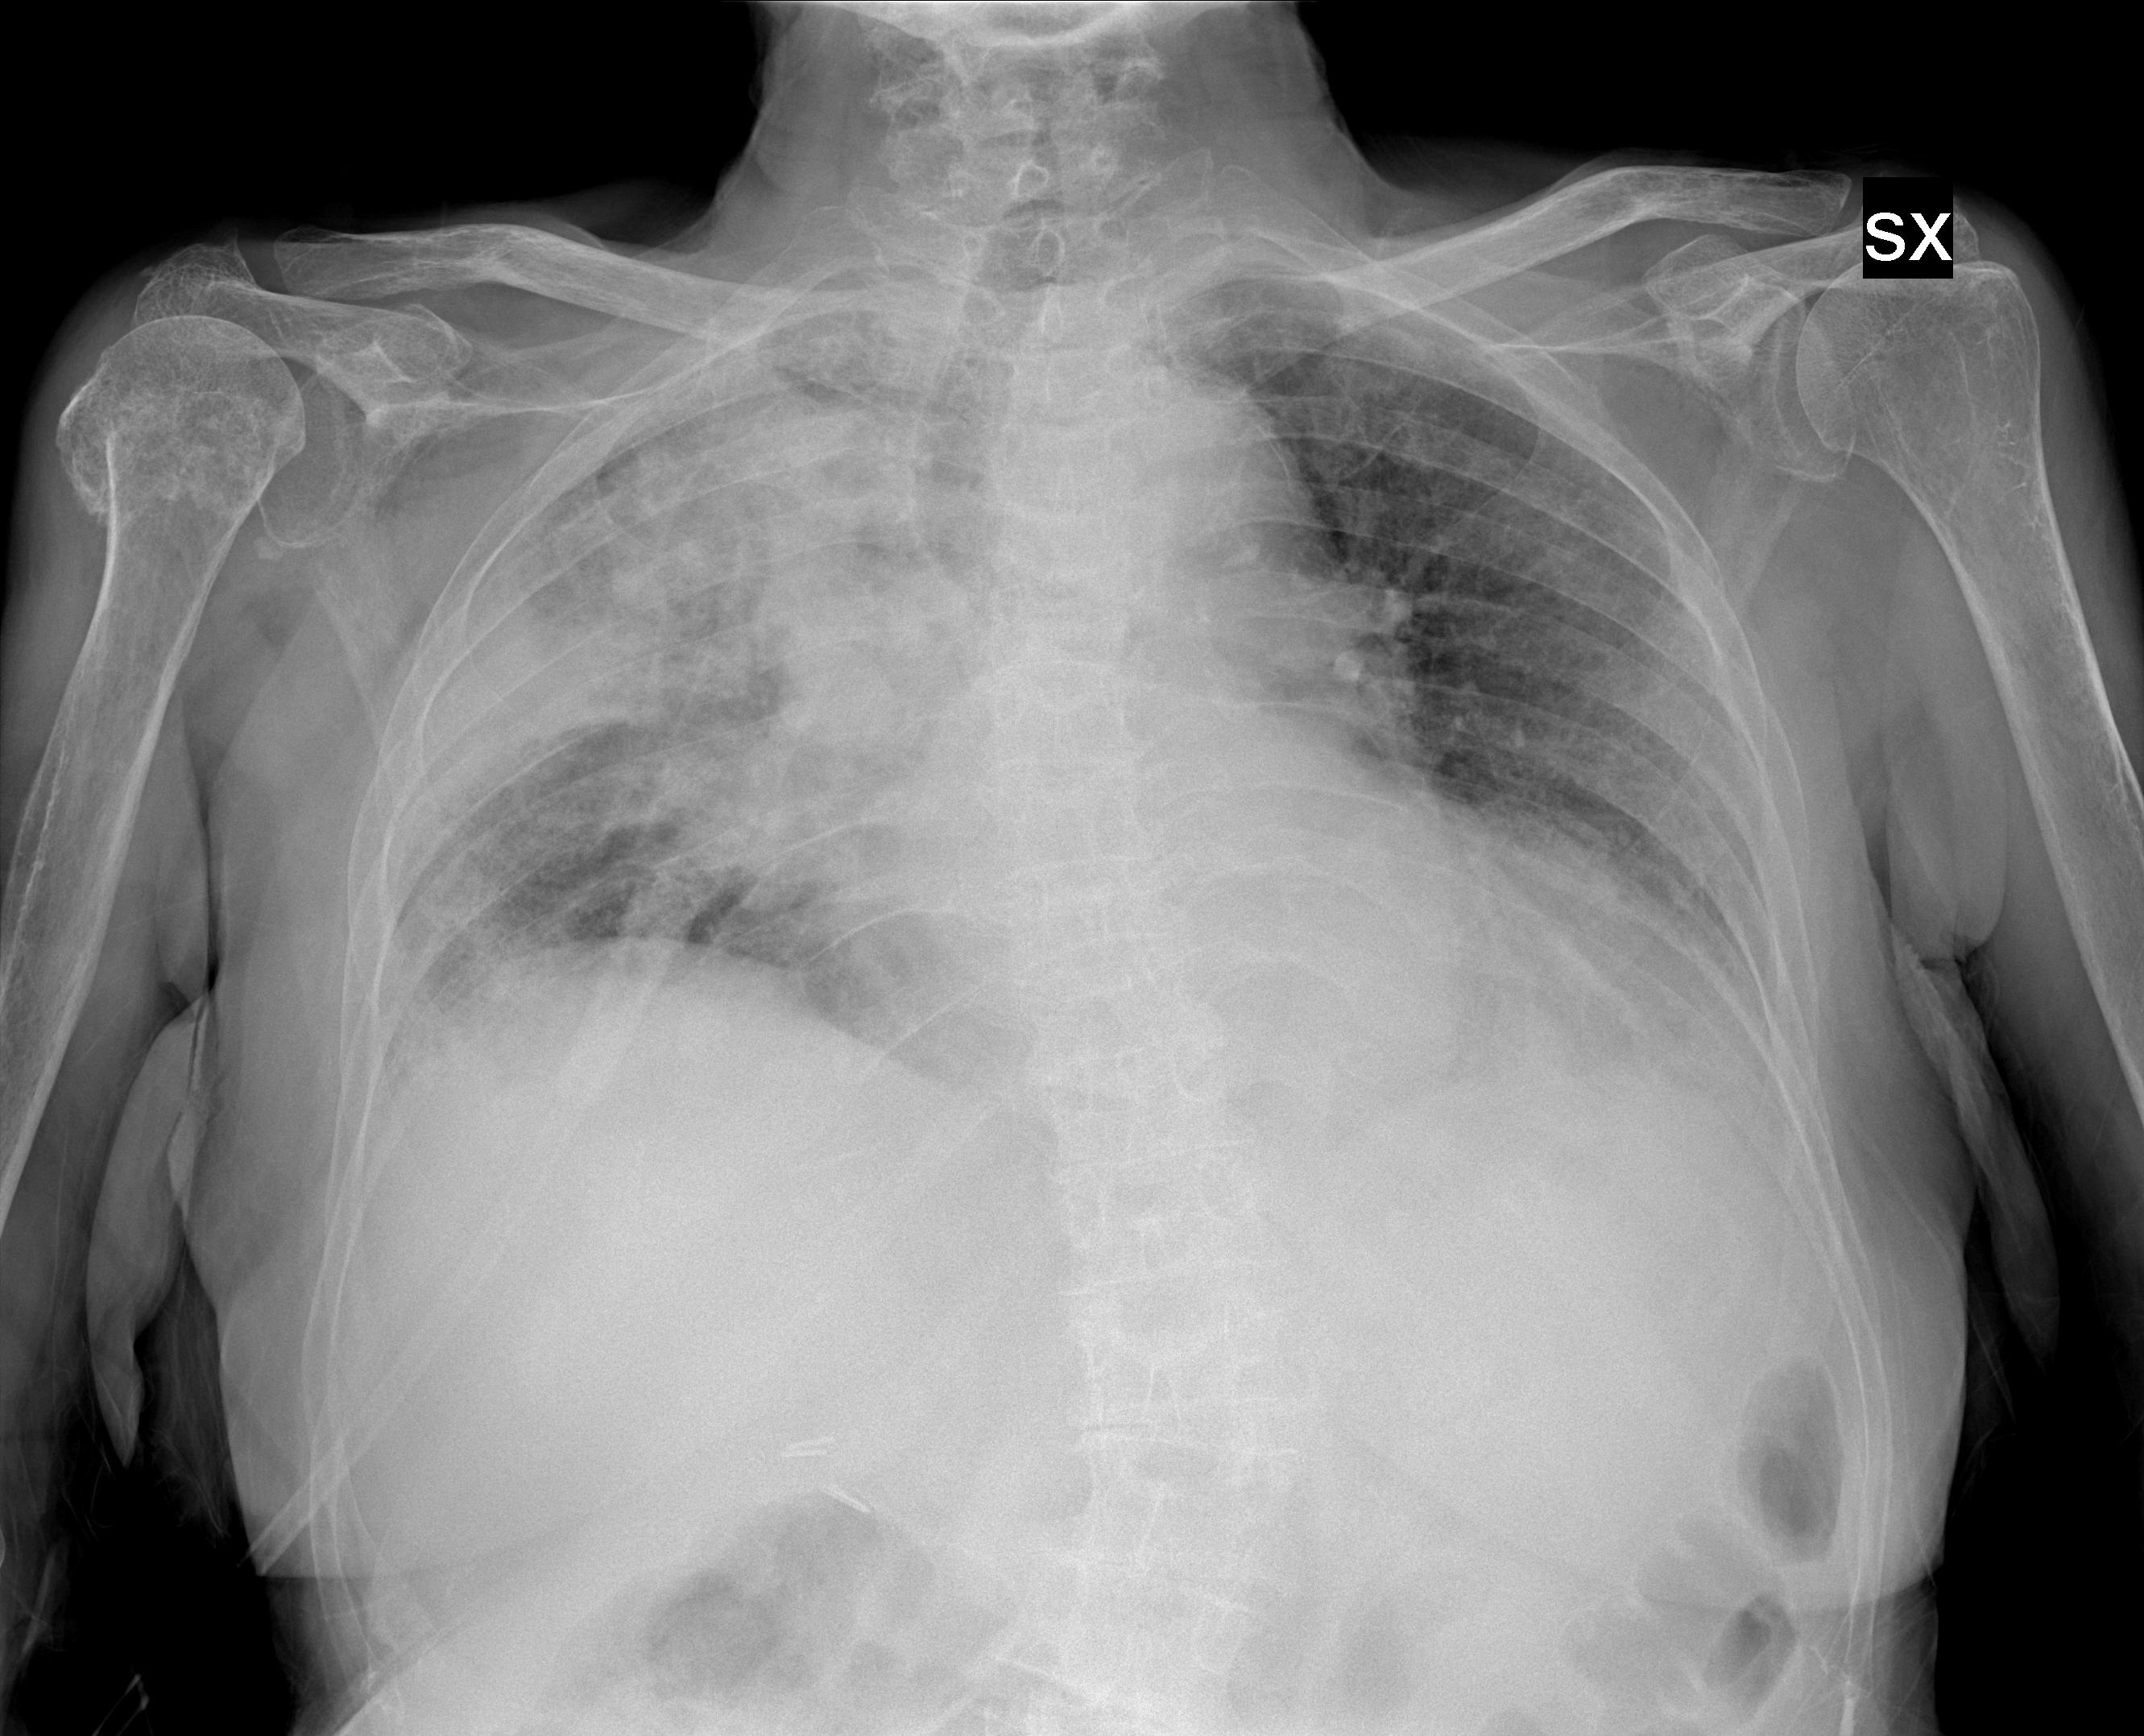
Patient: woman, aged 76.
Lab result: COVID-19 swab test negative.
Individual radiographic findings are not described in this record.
CXR, anteroposterior (AP).
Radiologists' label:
Radiological finding recorded.